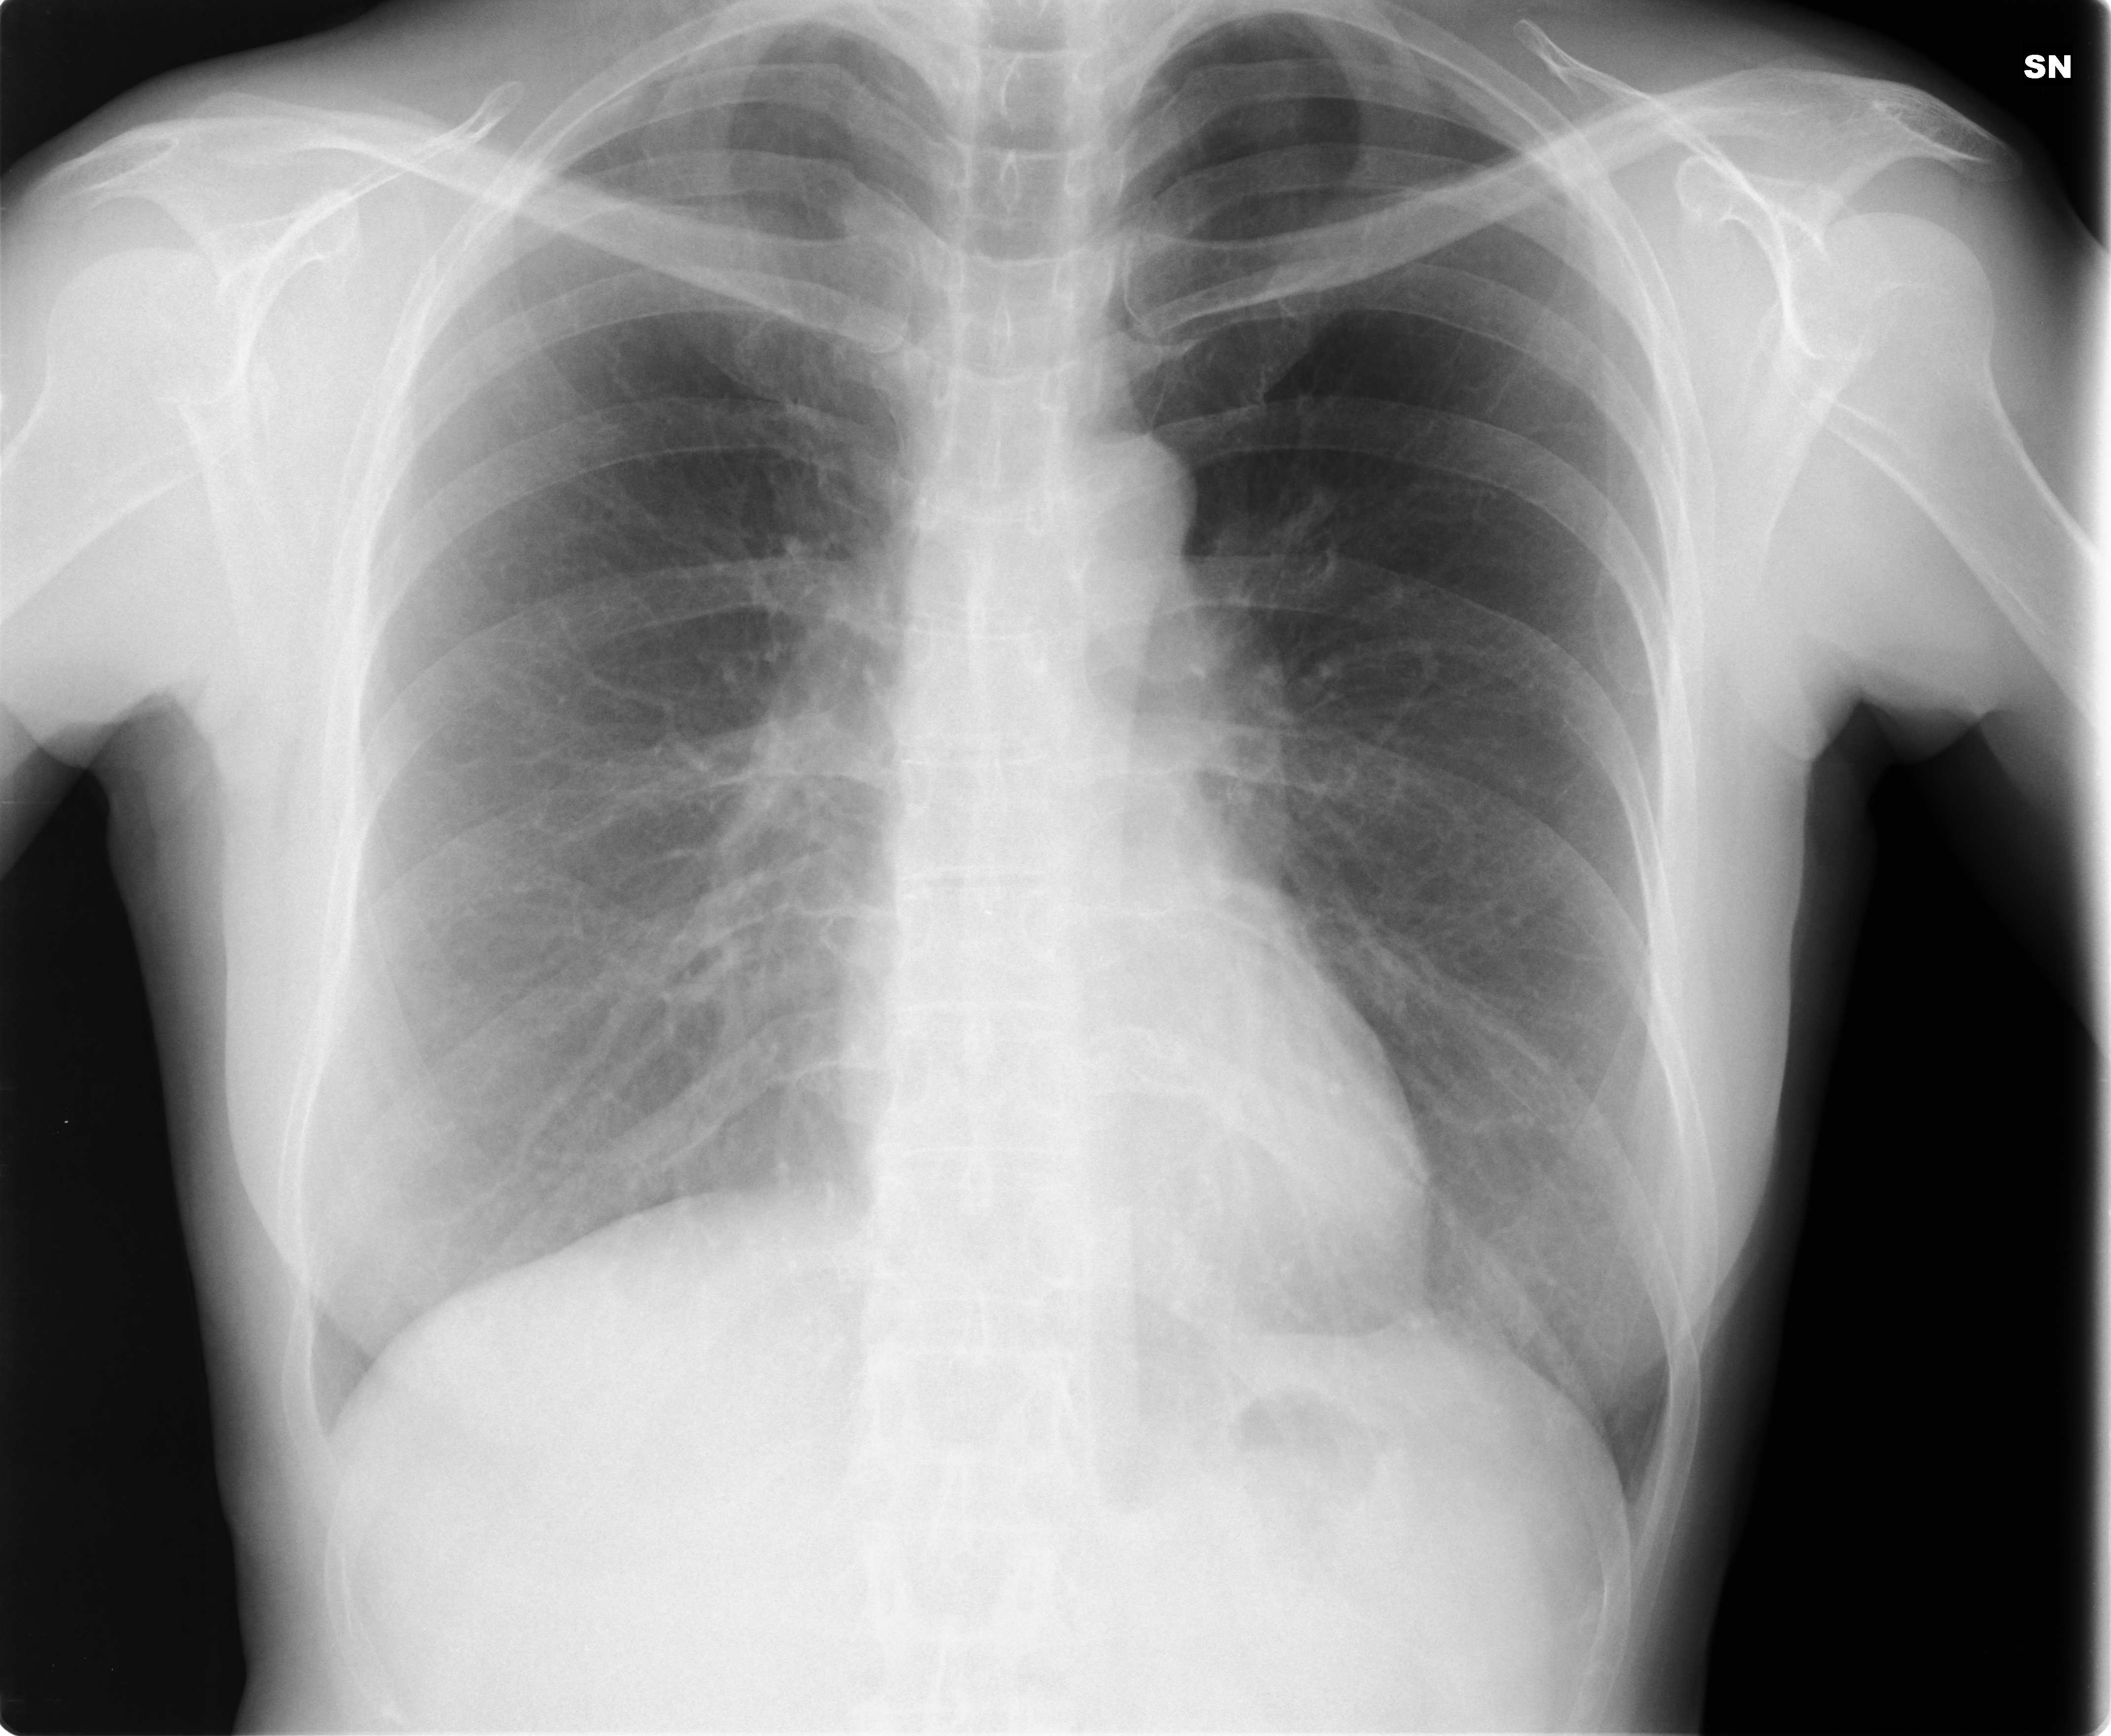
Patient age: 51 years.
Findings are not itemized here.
Examination: chest X-ray
Radiologist review: no apparent lung pathology
COVID-19 swab: positive (virus detected)